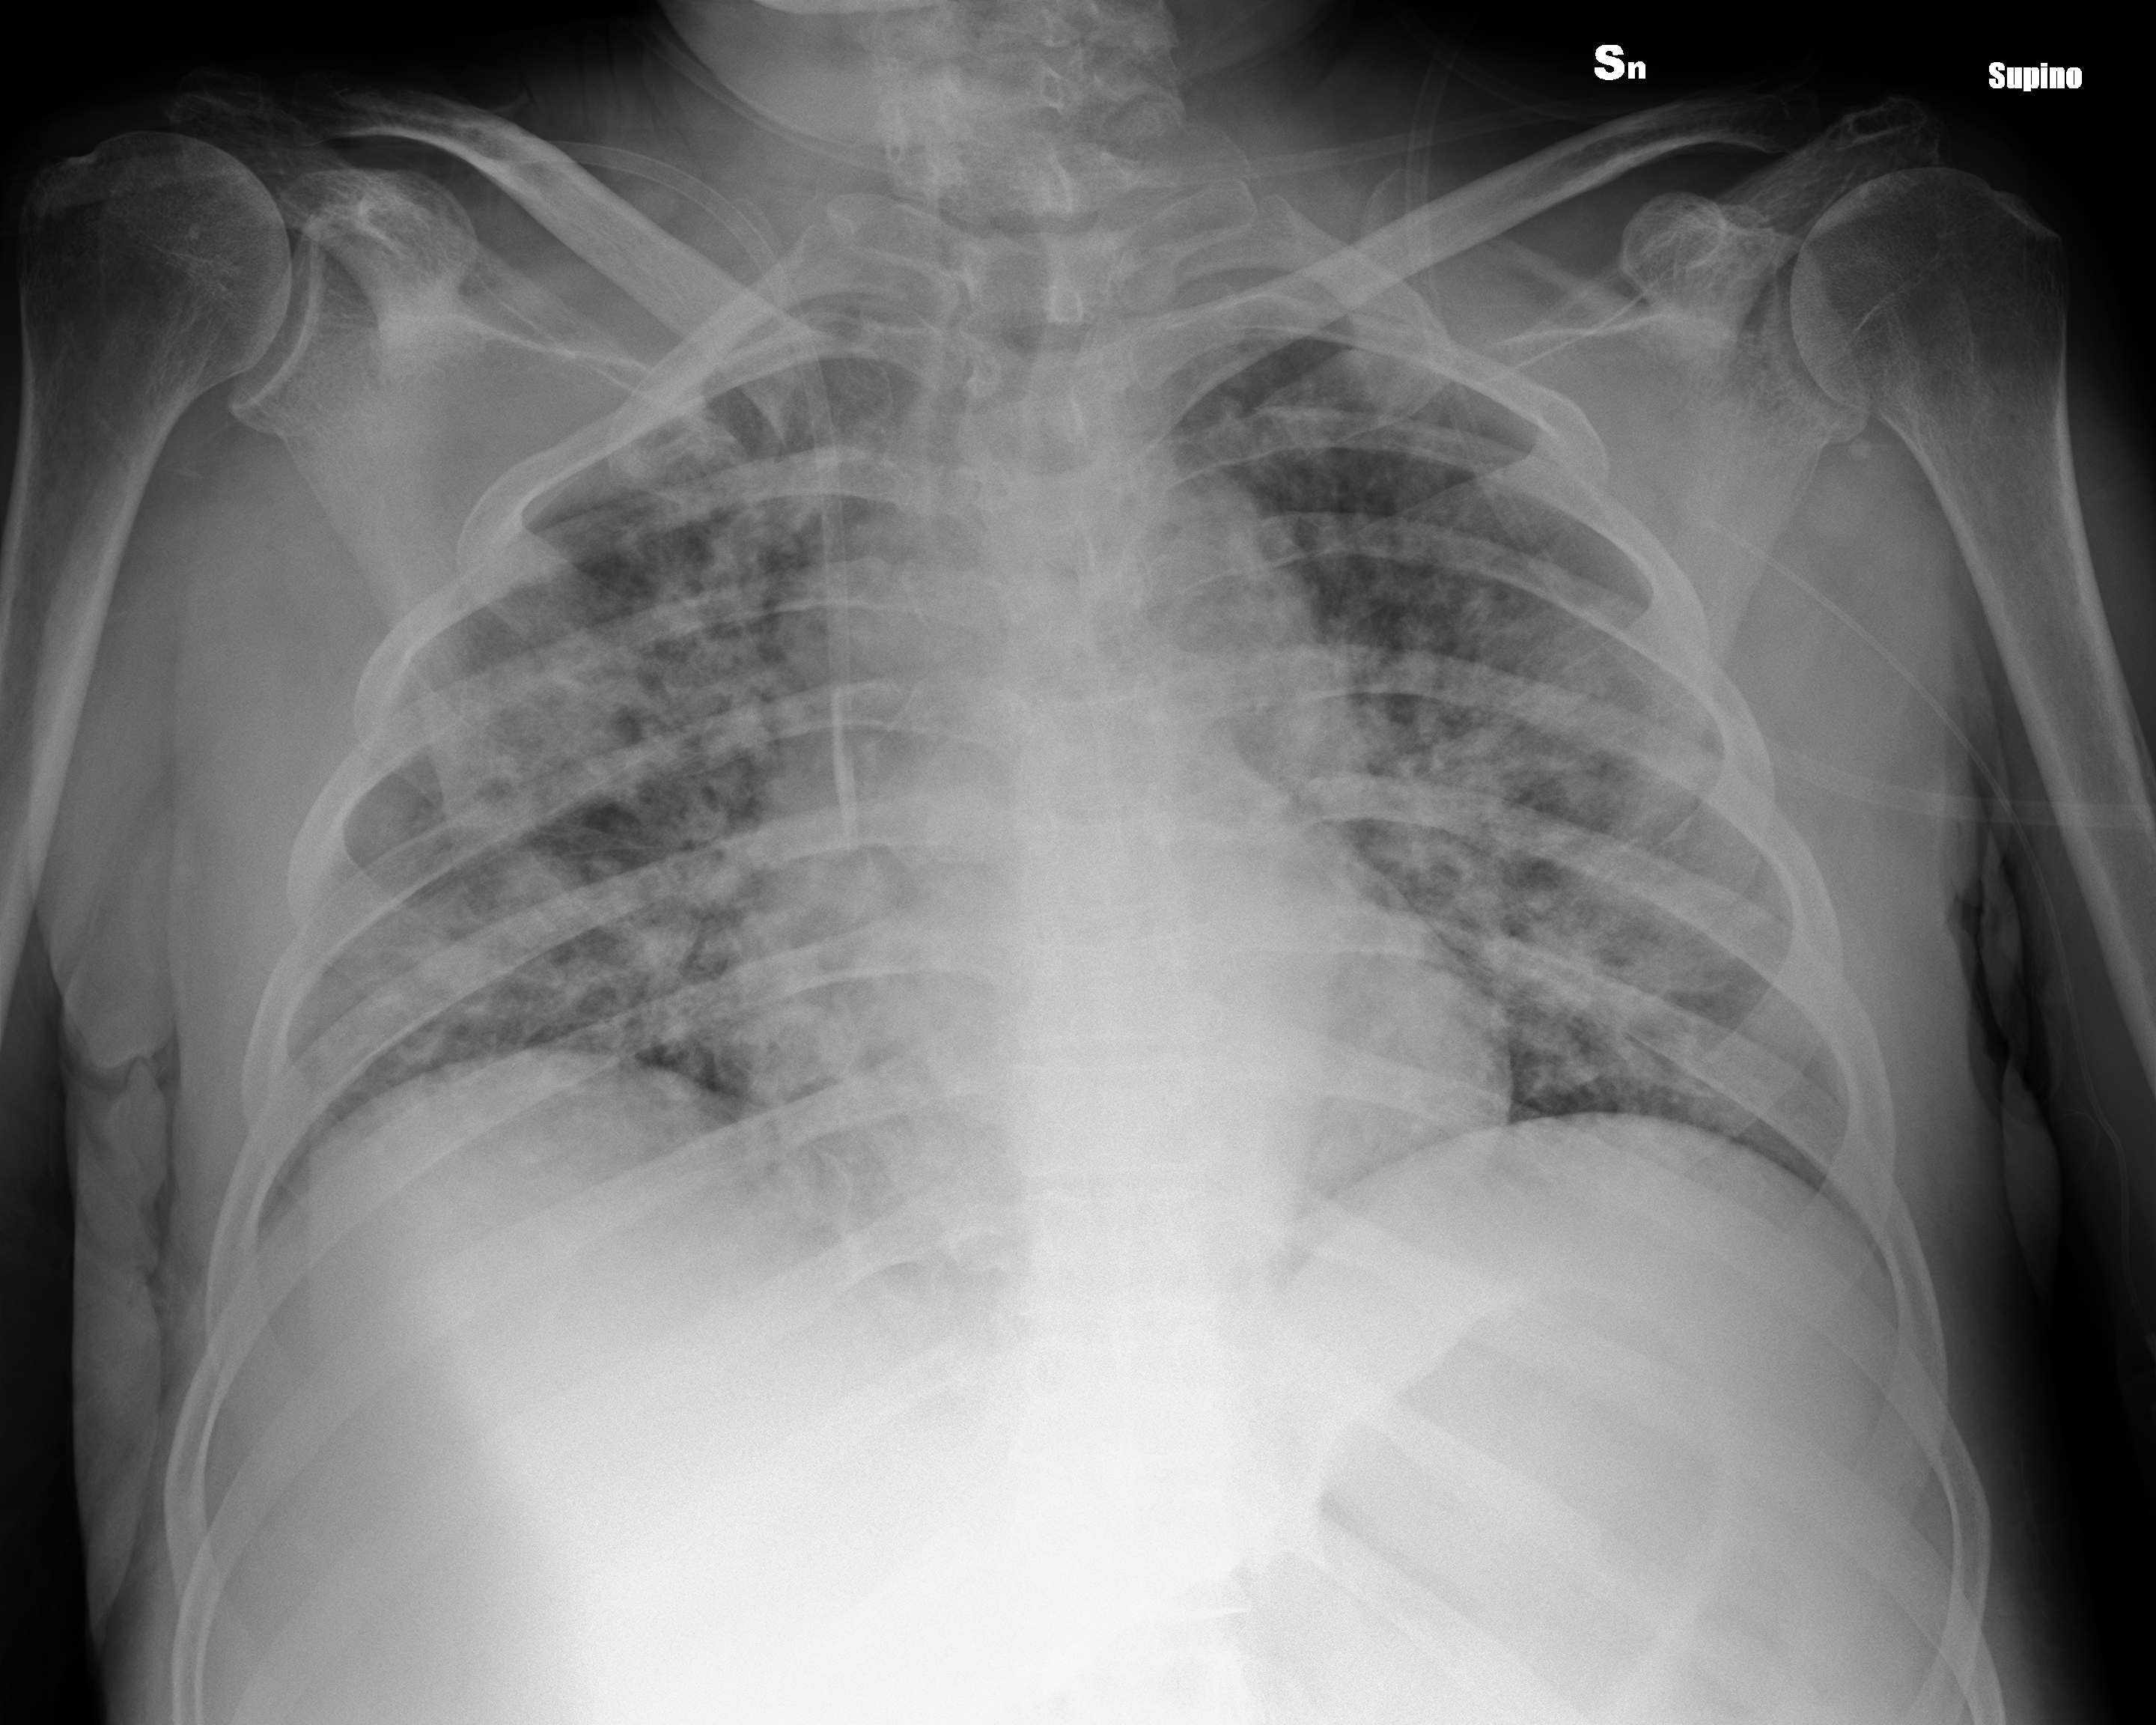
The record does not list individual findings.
{
  "study": "CXR",
  "sars_cov_2_swab": "positive"
}